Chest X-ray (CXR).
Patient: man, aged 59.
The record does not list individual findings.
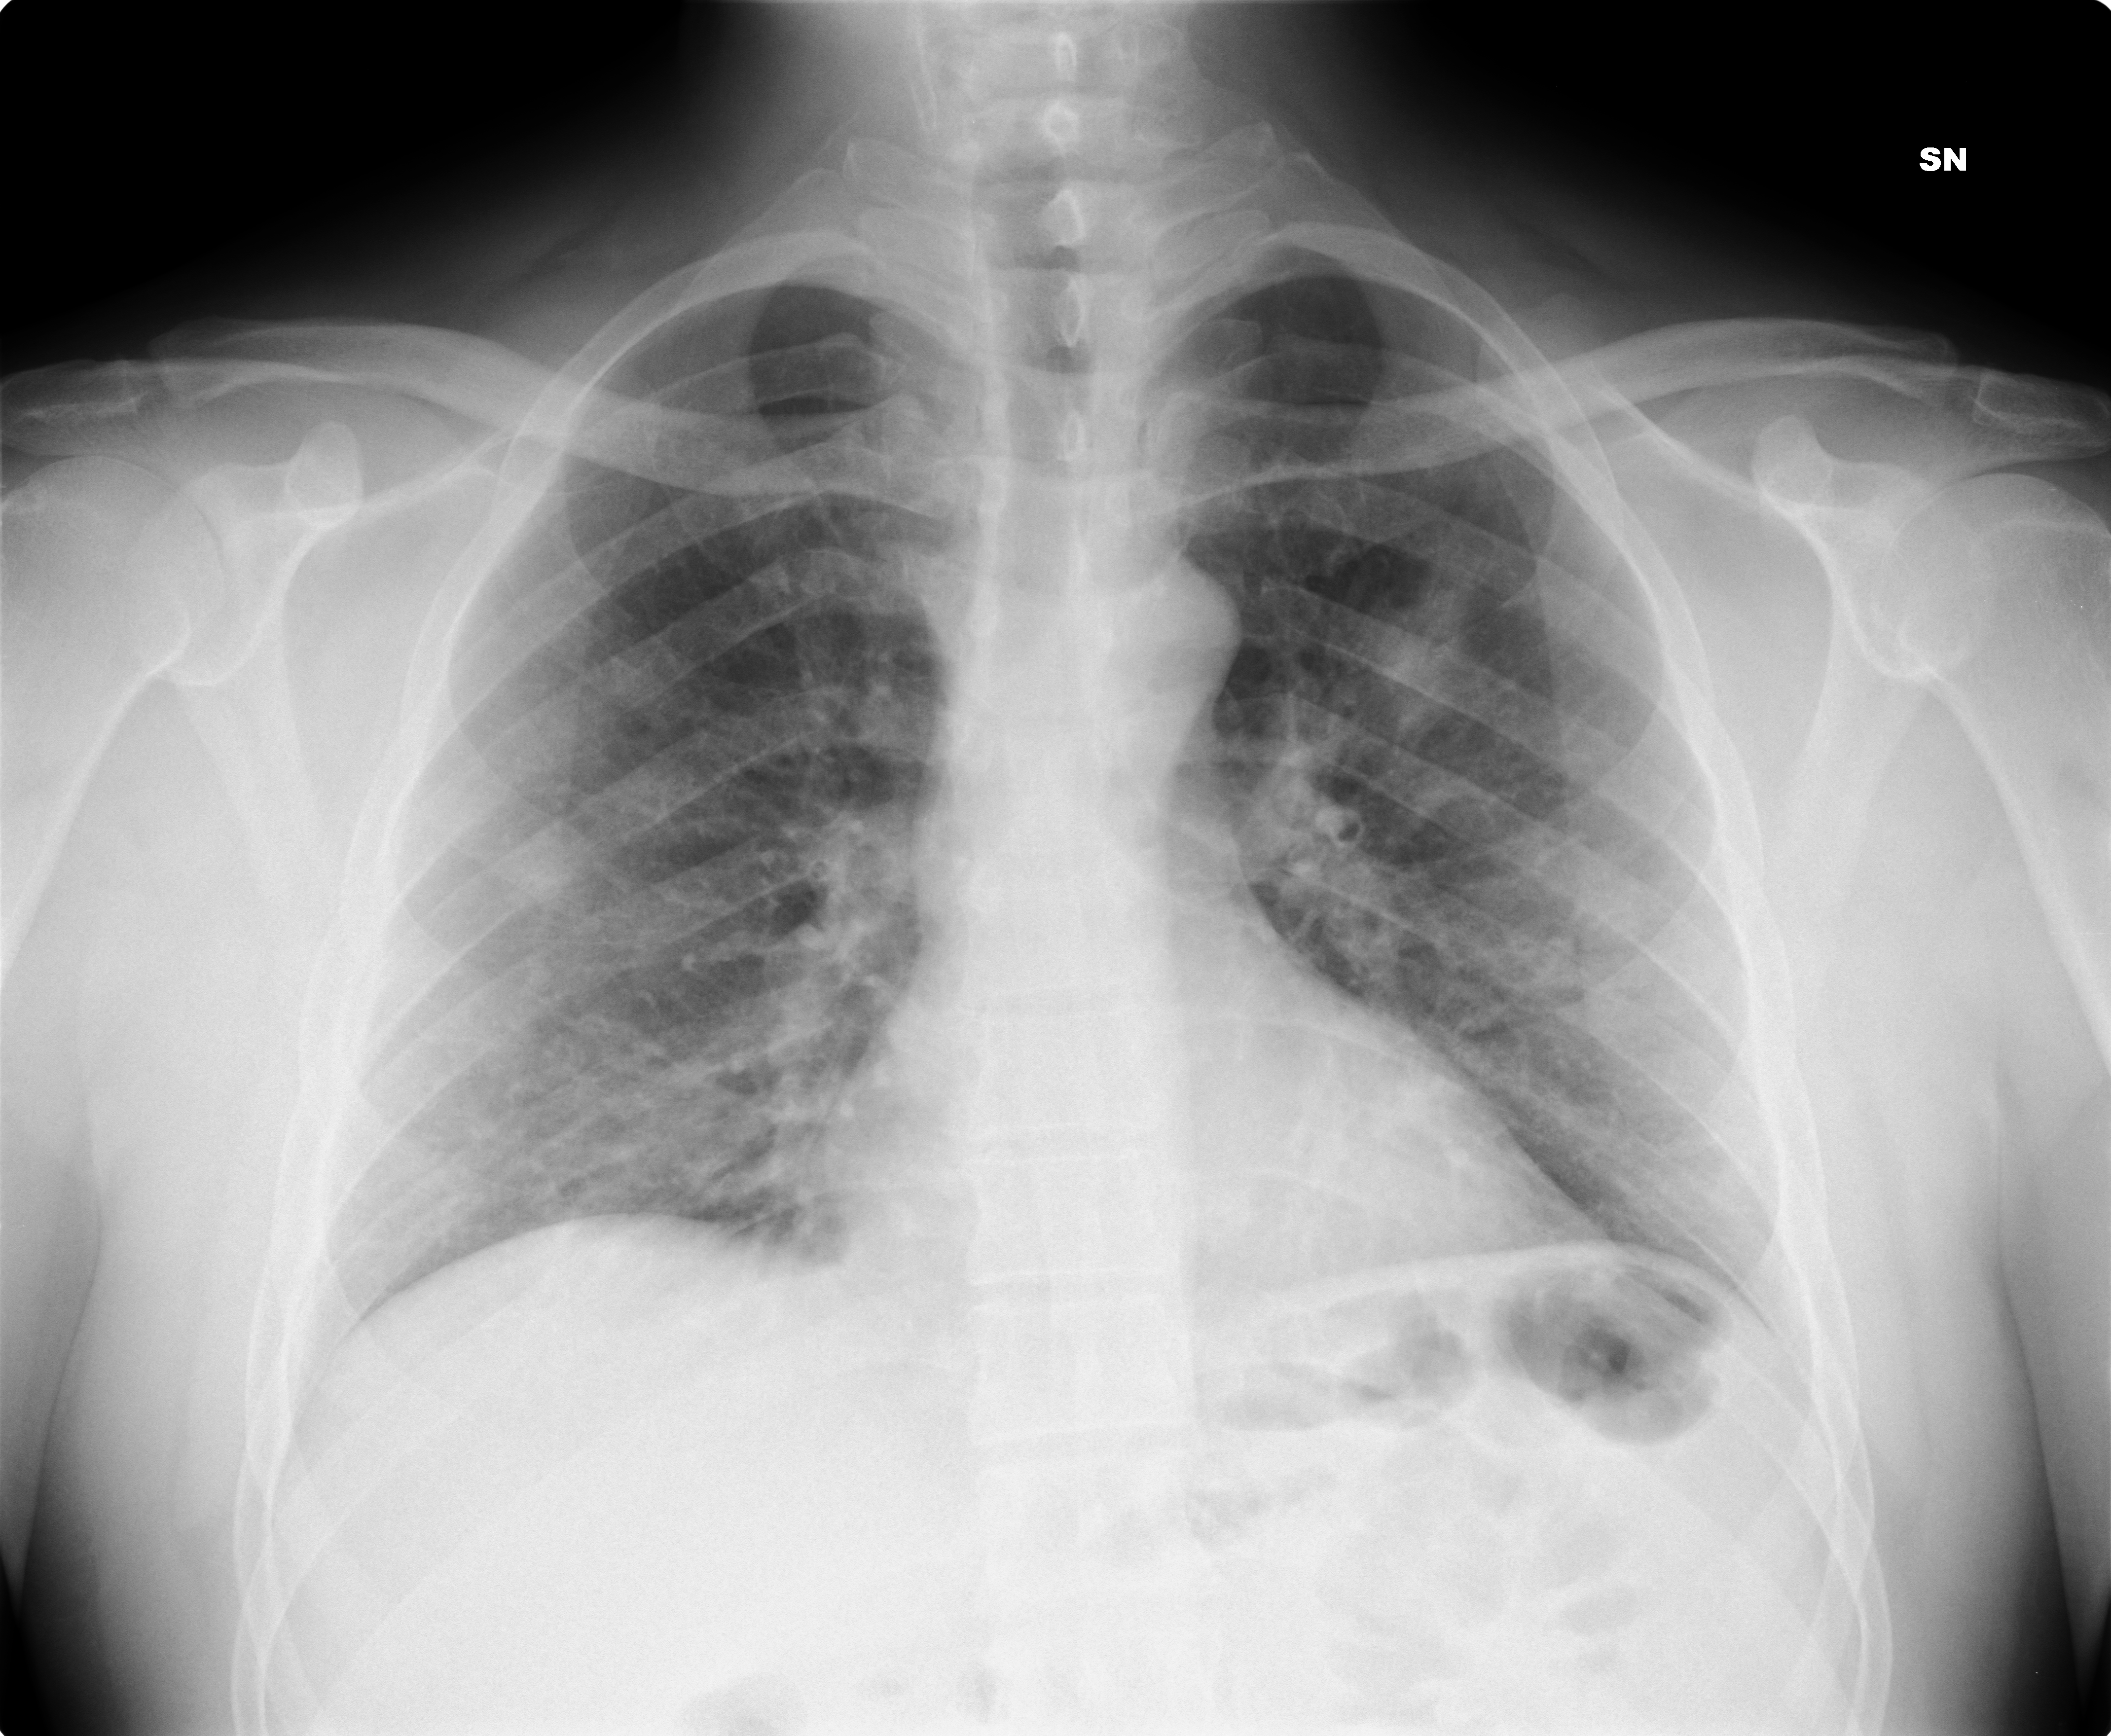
The nasopharyngeal swab was positive for SARS-CoV-2.
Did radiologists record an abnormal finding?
Yes. Radiologists recorded an abnormal finding.